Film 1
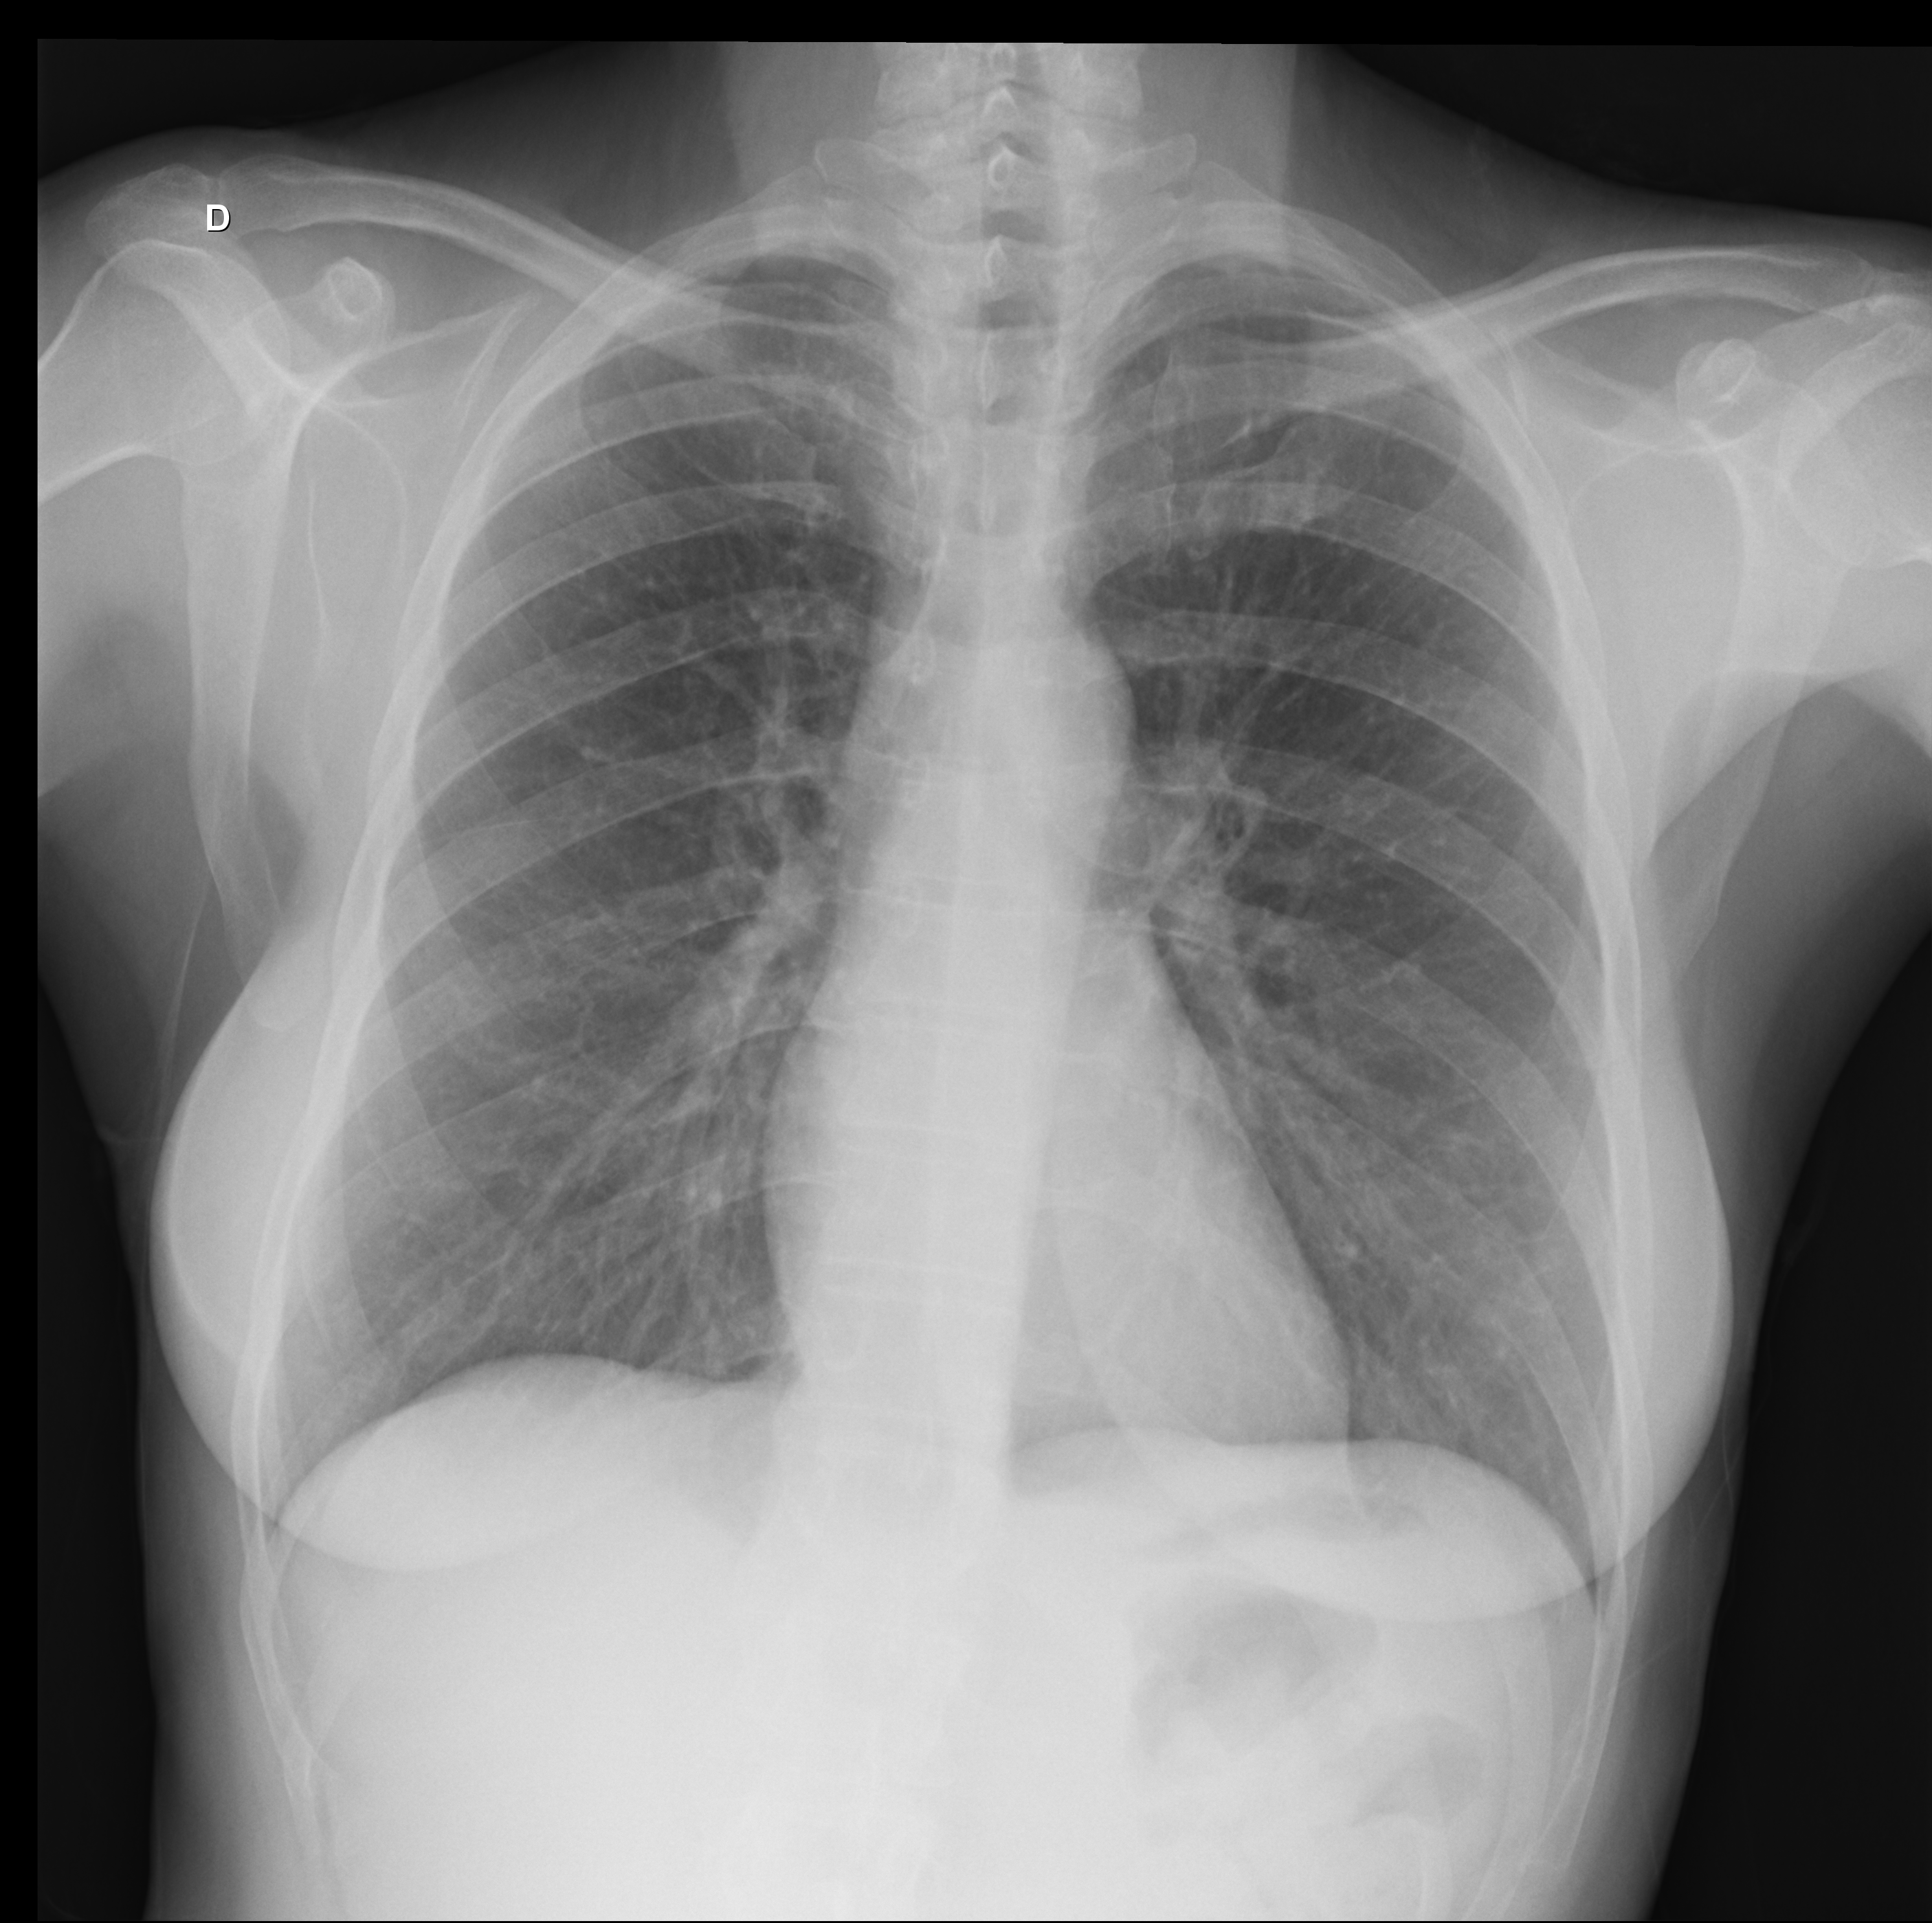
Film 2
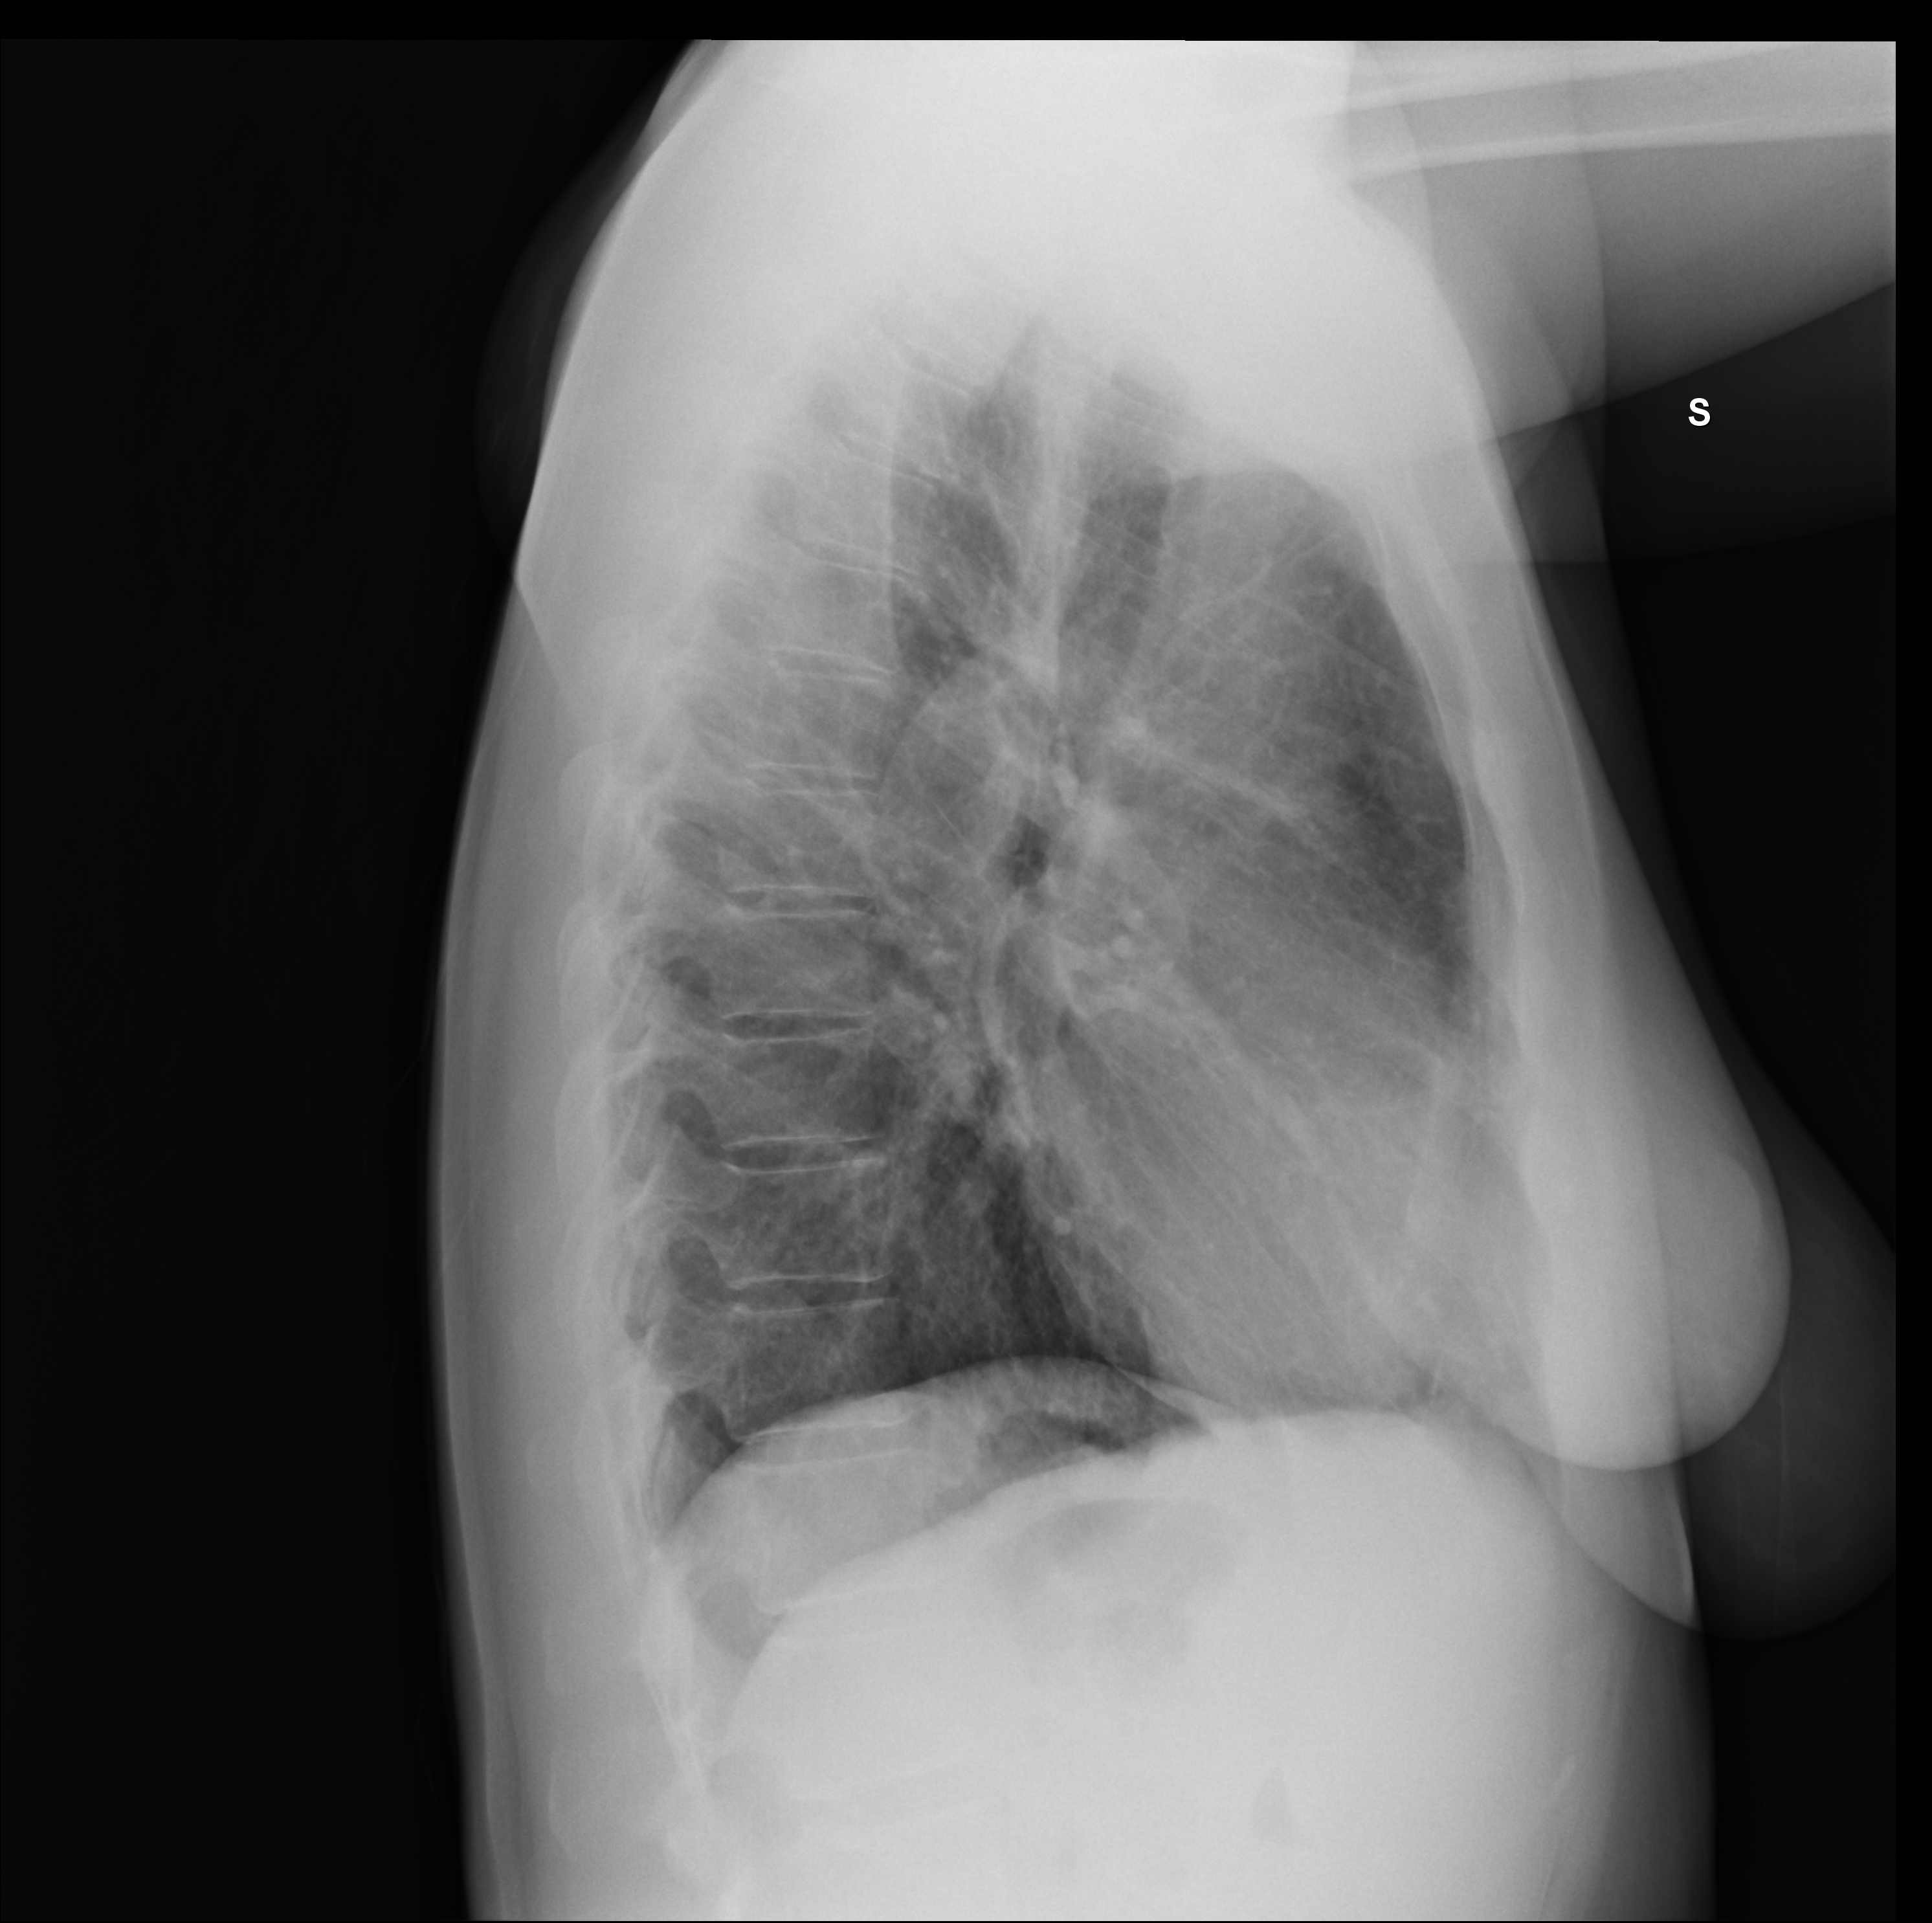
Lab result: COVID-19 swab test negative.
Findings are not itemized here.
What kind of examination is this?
Chest X-ray, two images: PA (Film 1), lateral (Film 2).
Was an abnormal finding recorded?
No. The examination was classed as showing no apparent lung pathology.